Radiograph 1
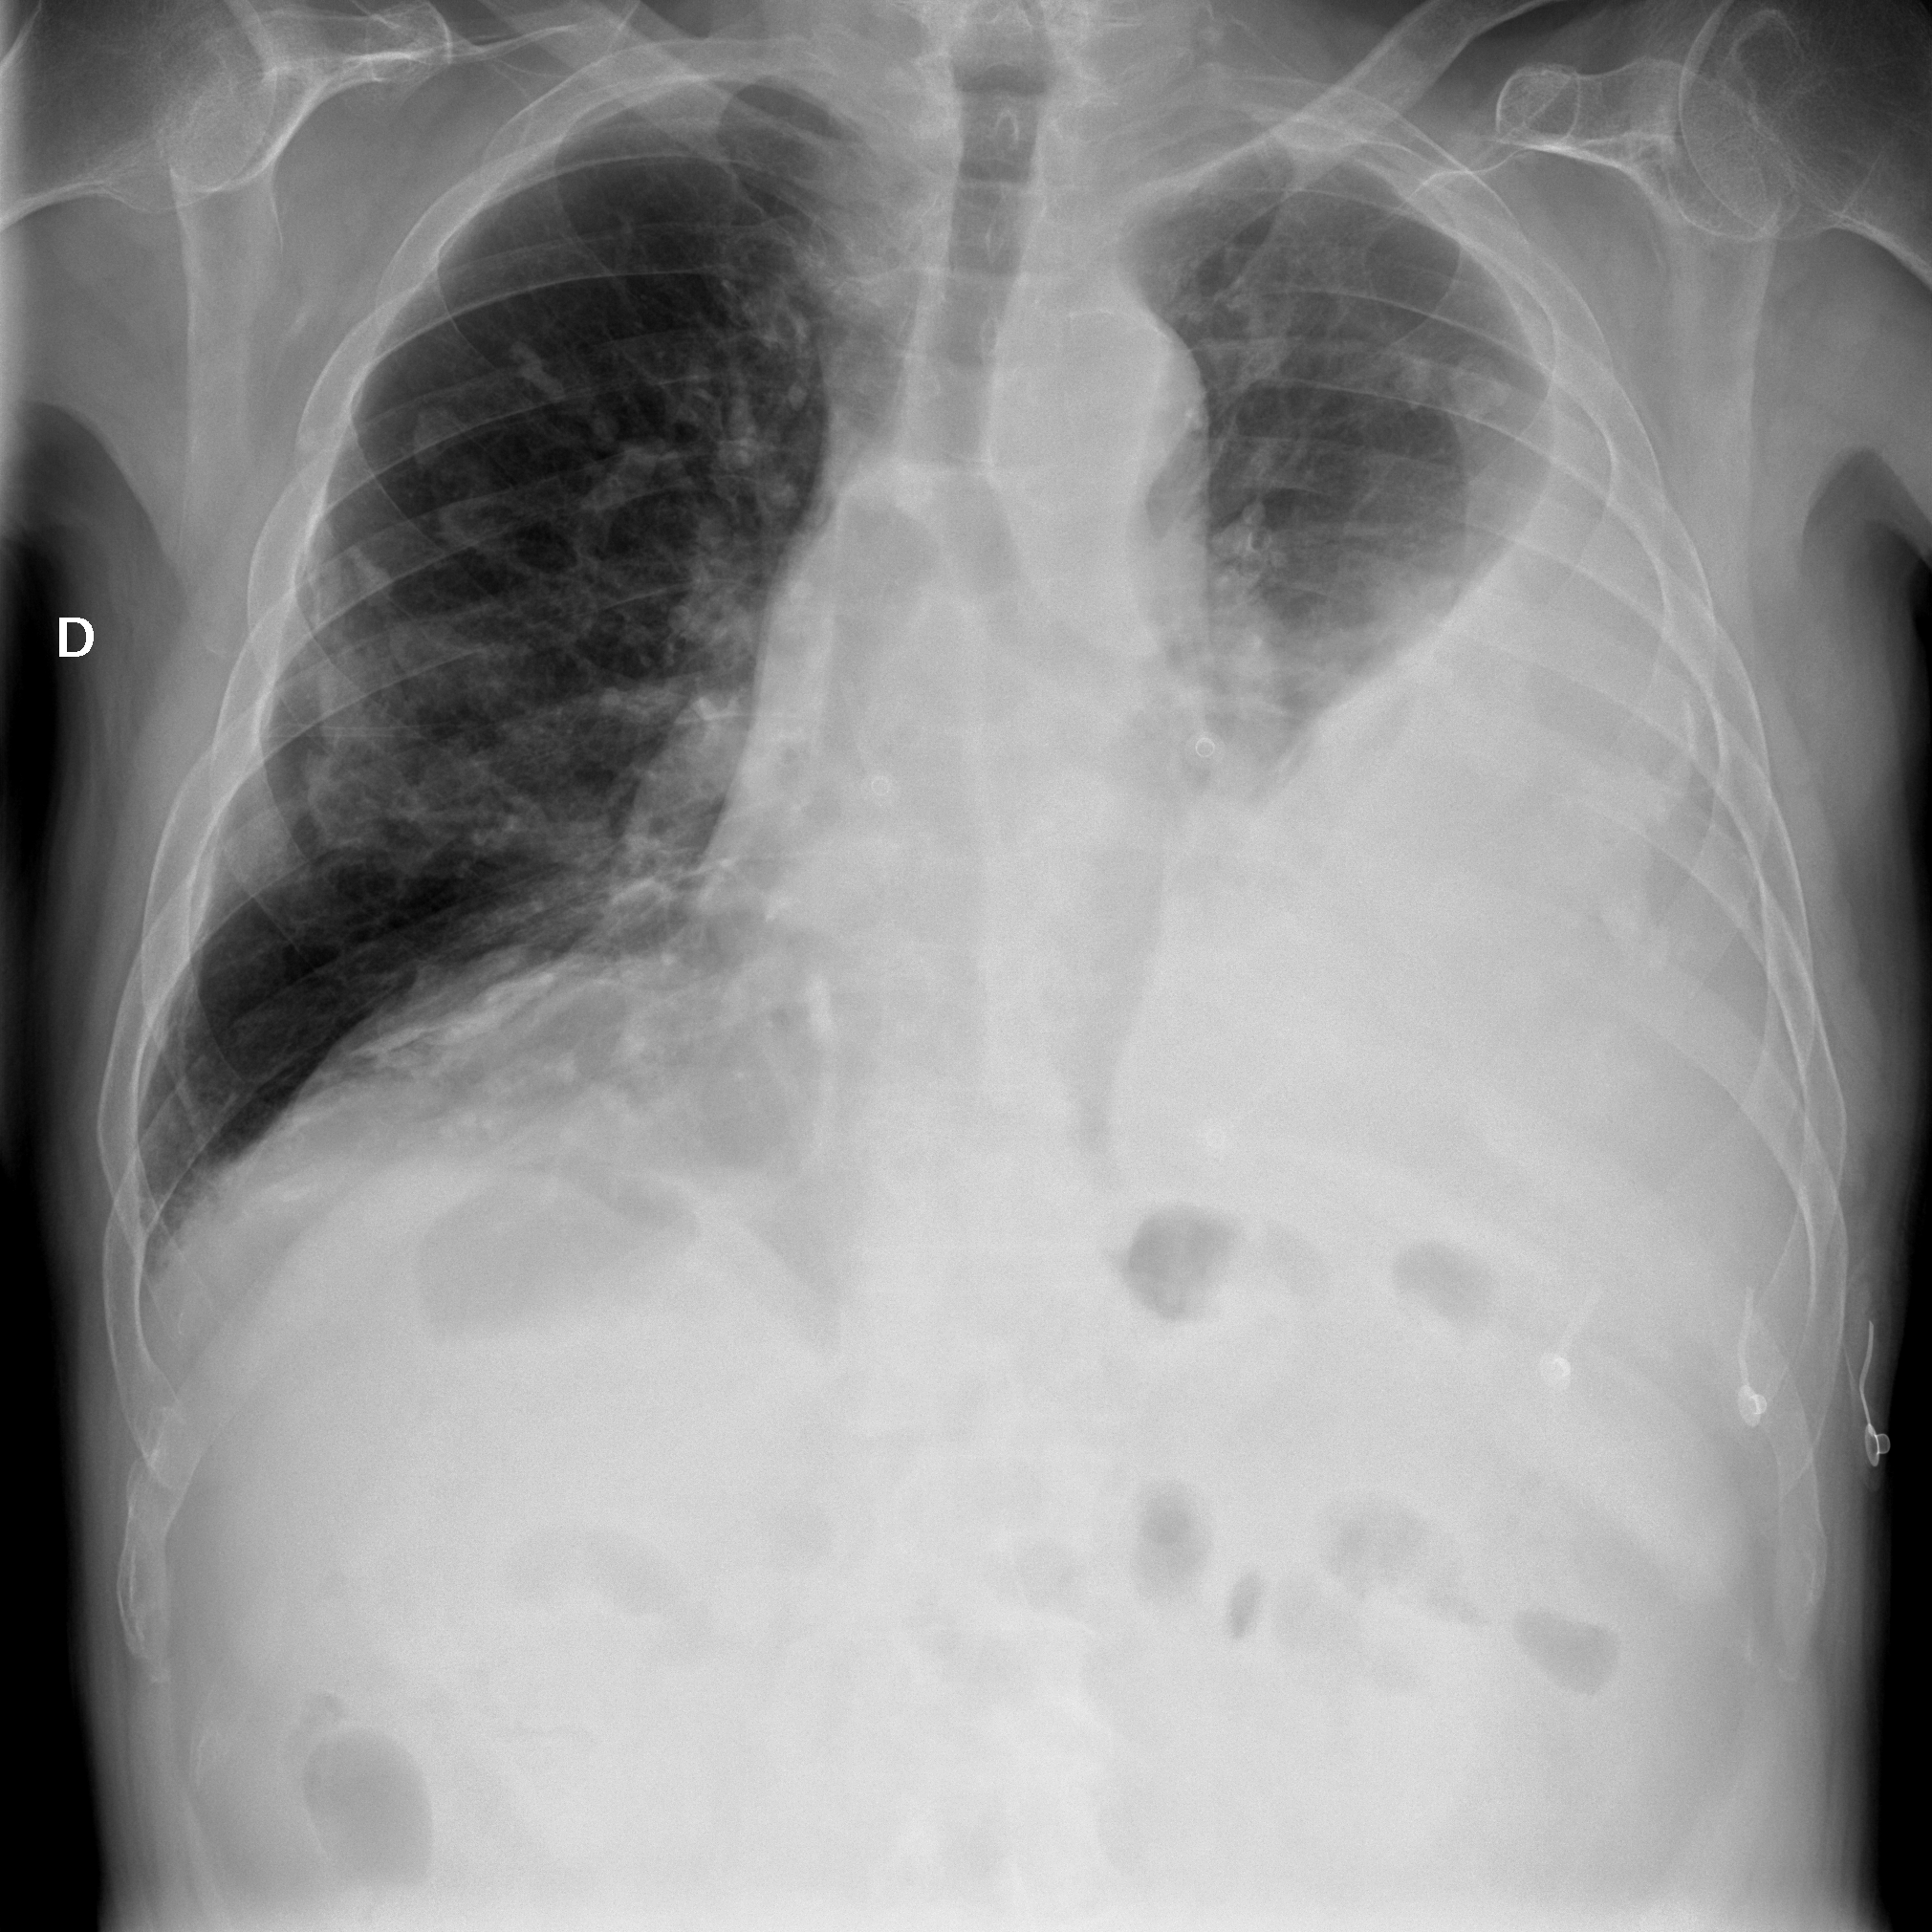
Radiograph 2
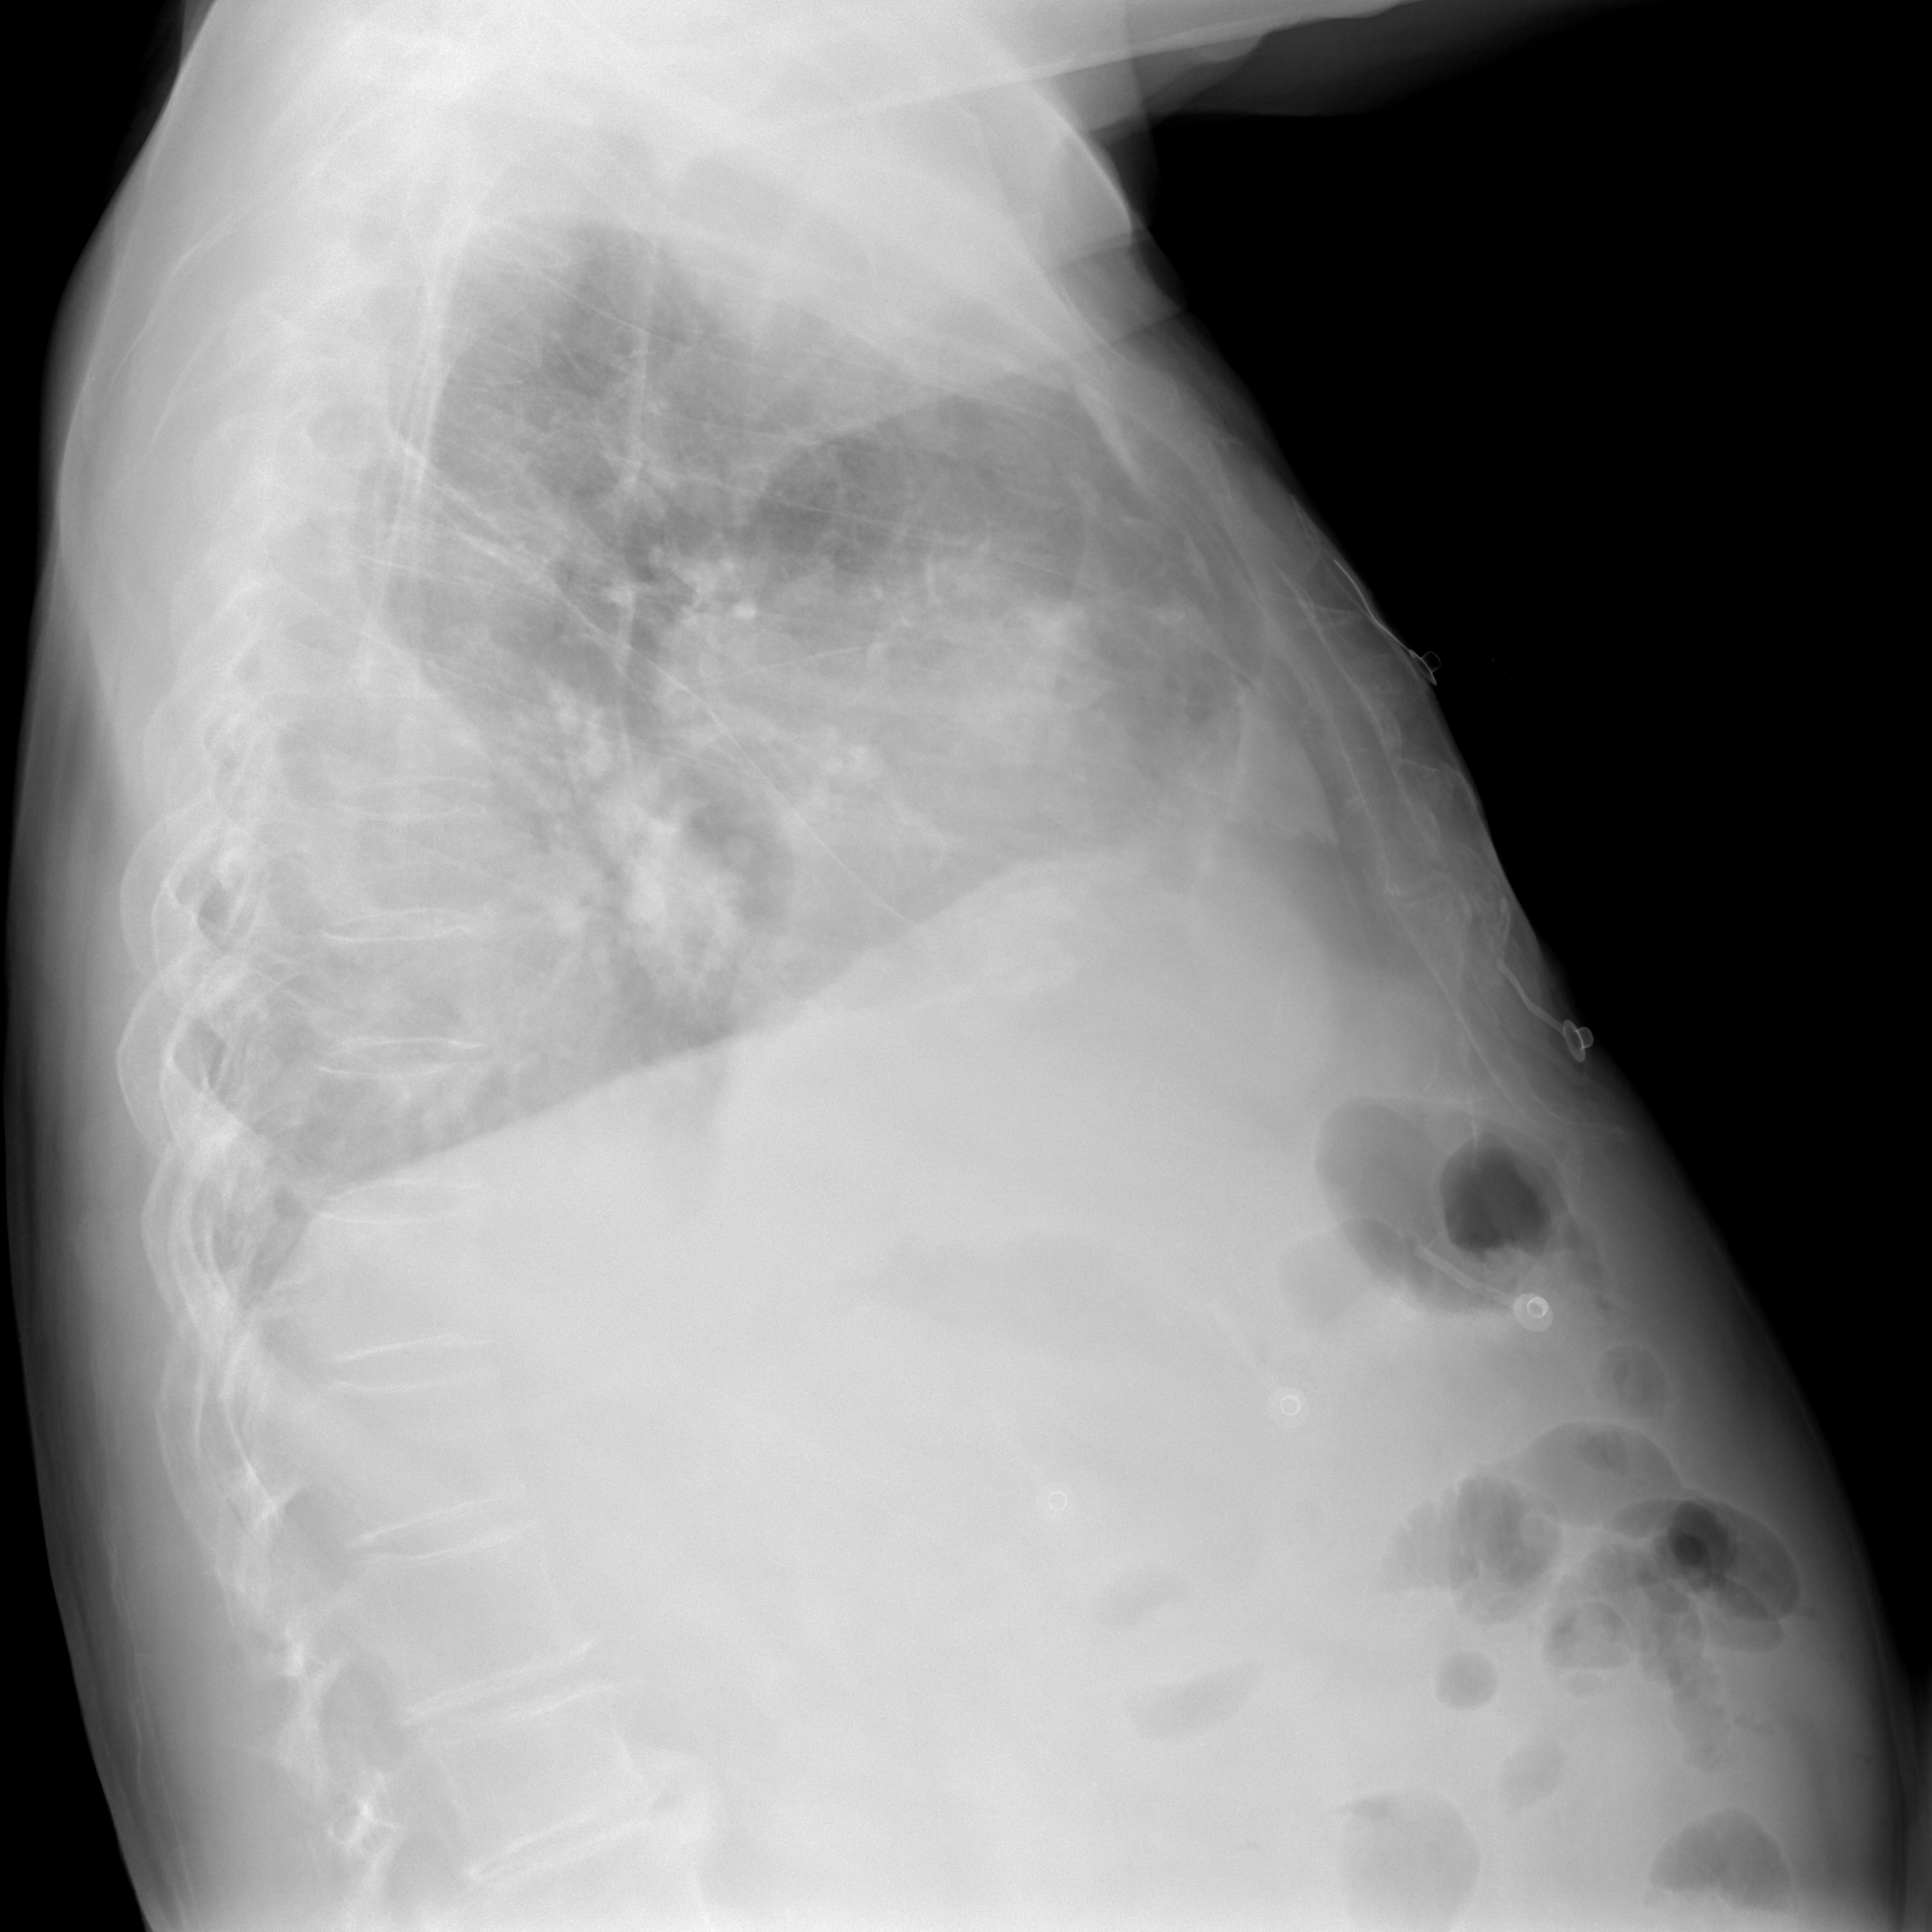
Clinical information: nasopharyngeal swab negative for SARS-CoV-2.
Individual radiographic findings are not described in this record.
Examination: chest radiography. Views: lateral (Radiograph 2).
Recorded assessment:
Abnormal finding present.